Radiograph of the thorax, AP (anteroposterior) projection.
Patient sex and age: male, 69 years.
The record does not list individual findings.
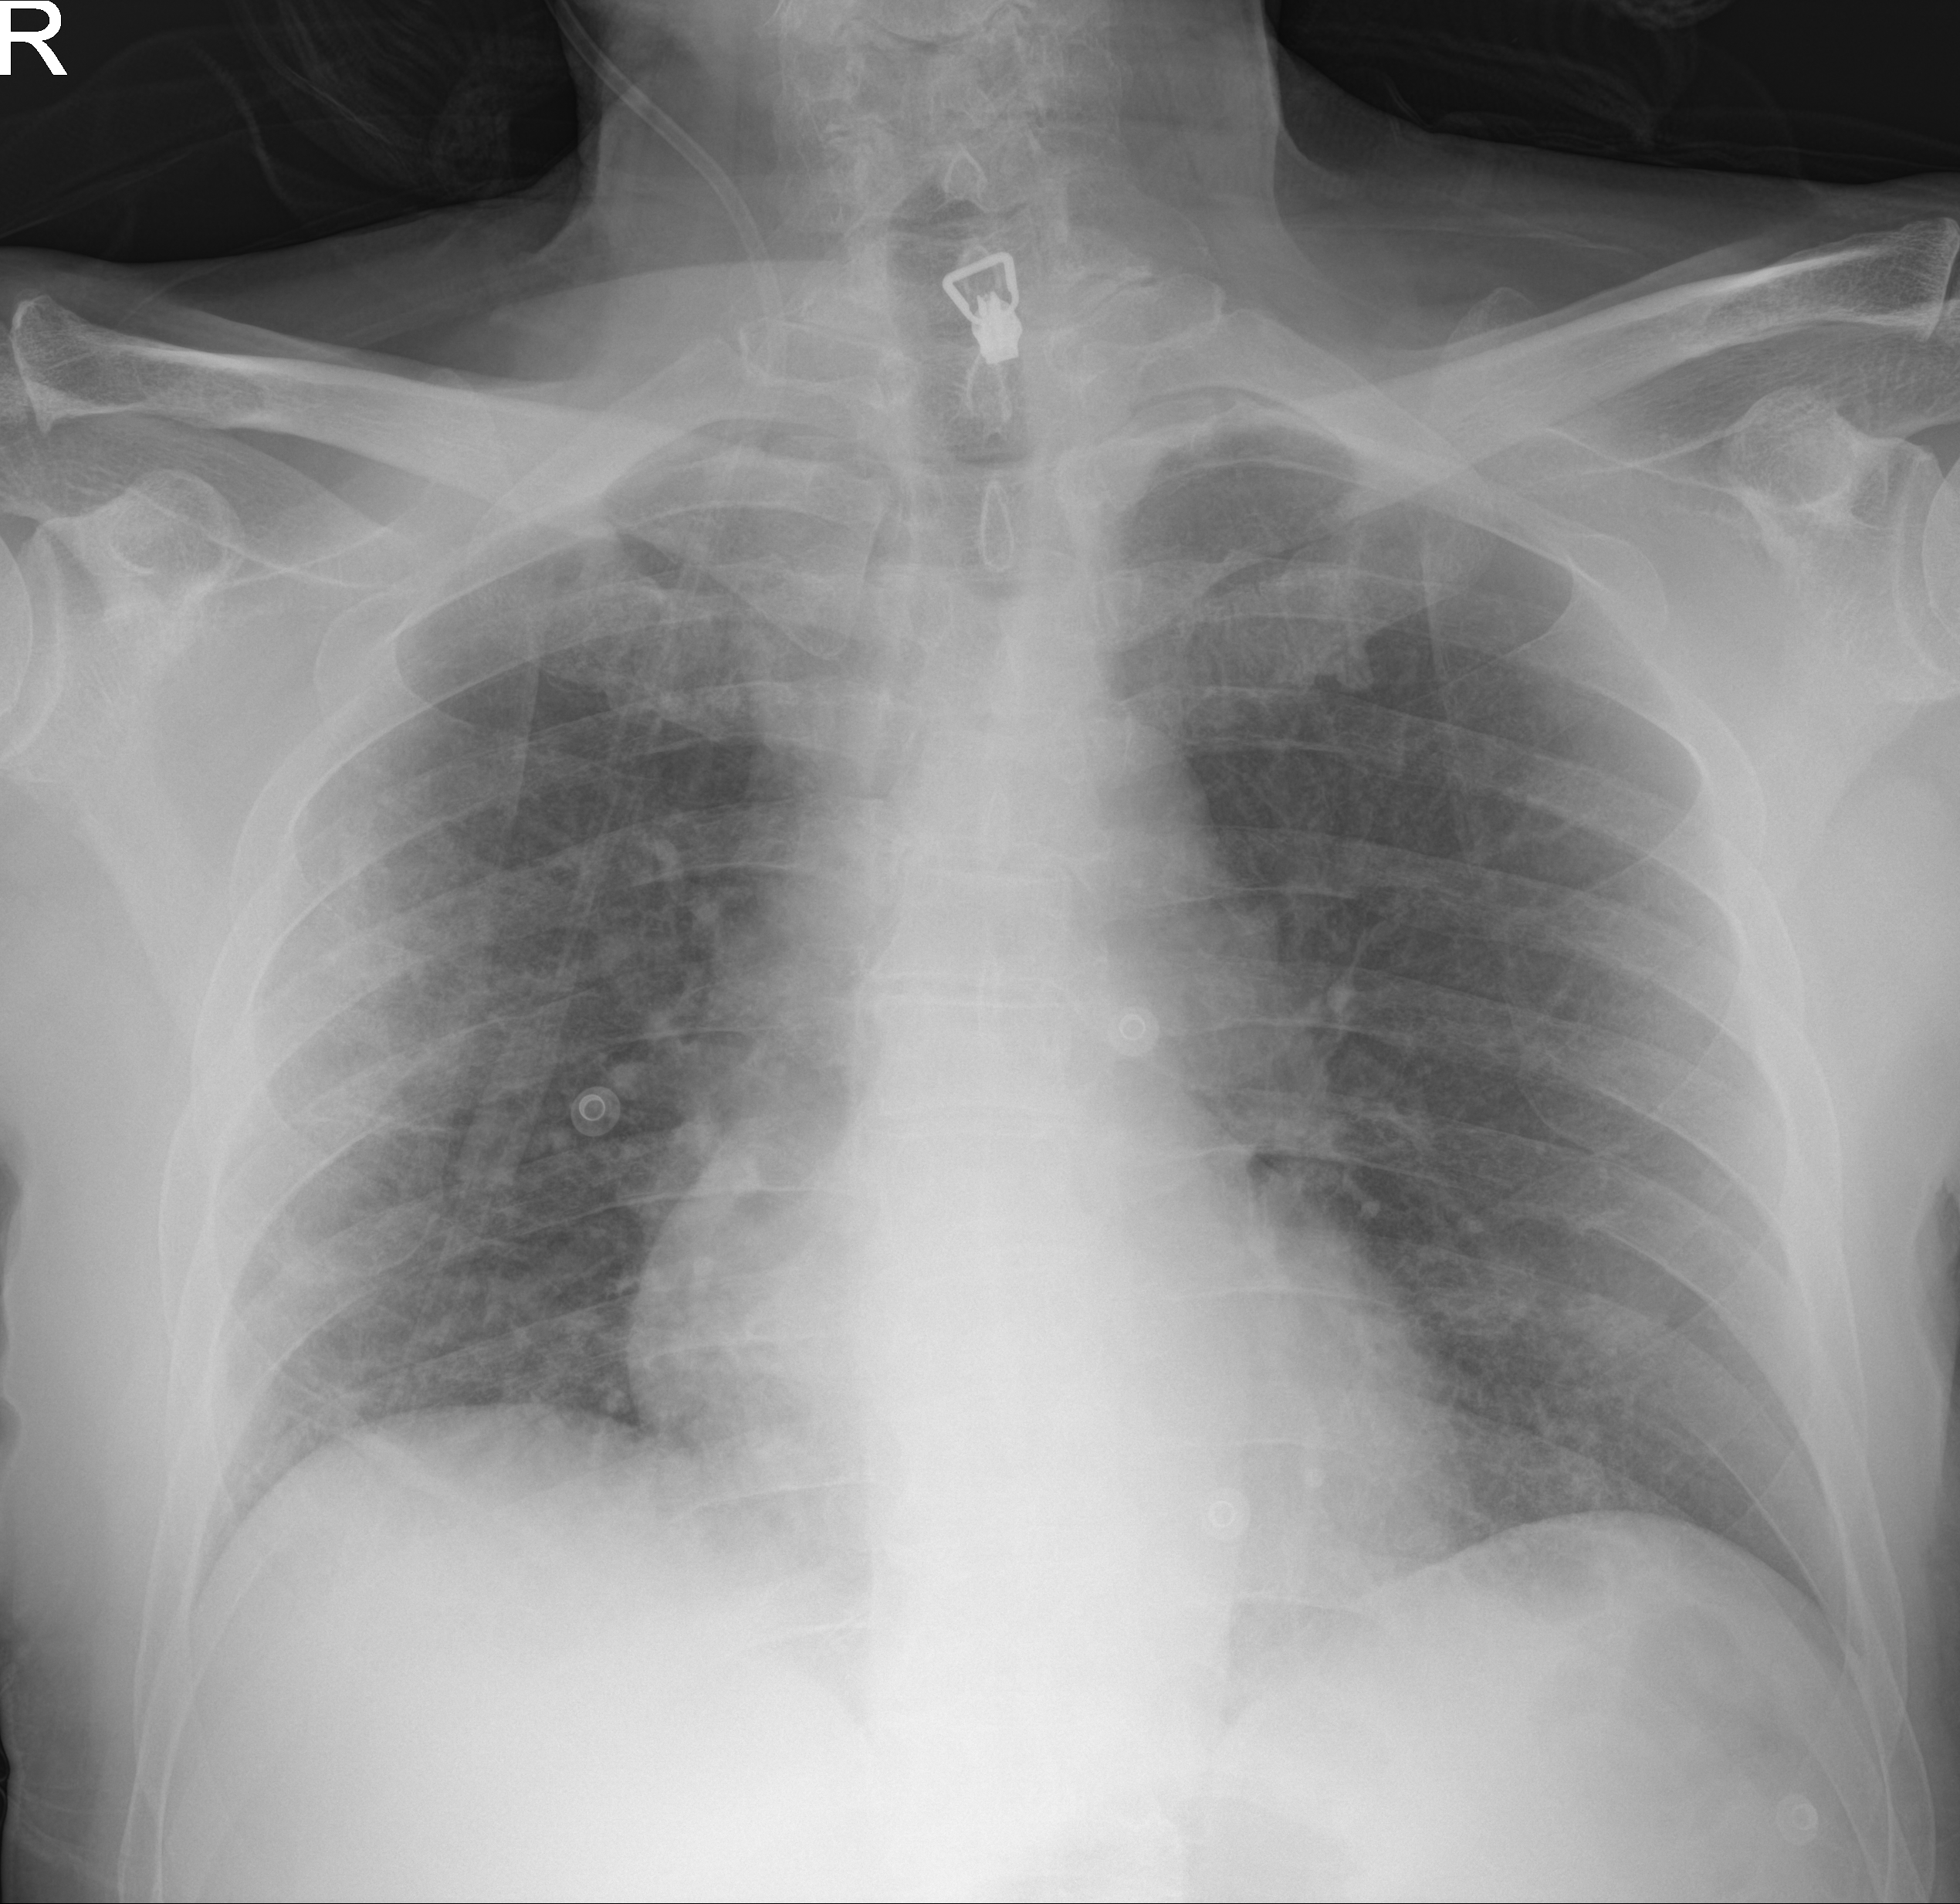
A nasopharyngeal swab confirmed SARS-CoV-2 infection in this patient.